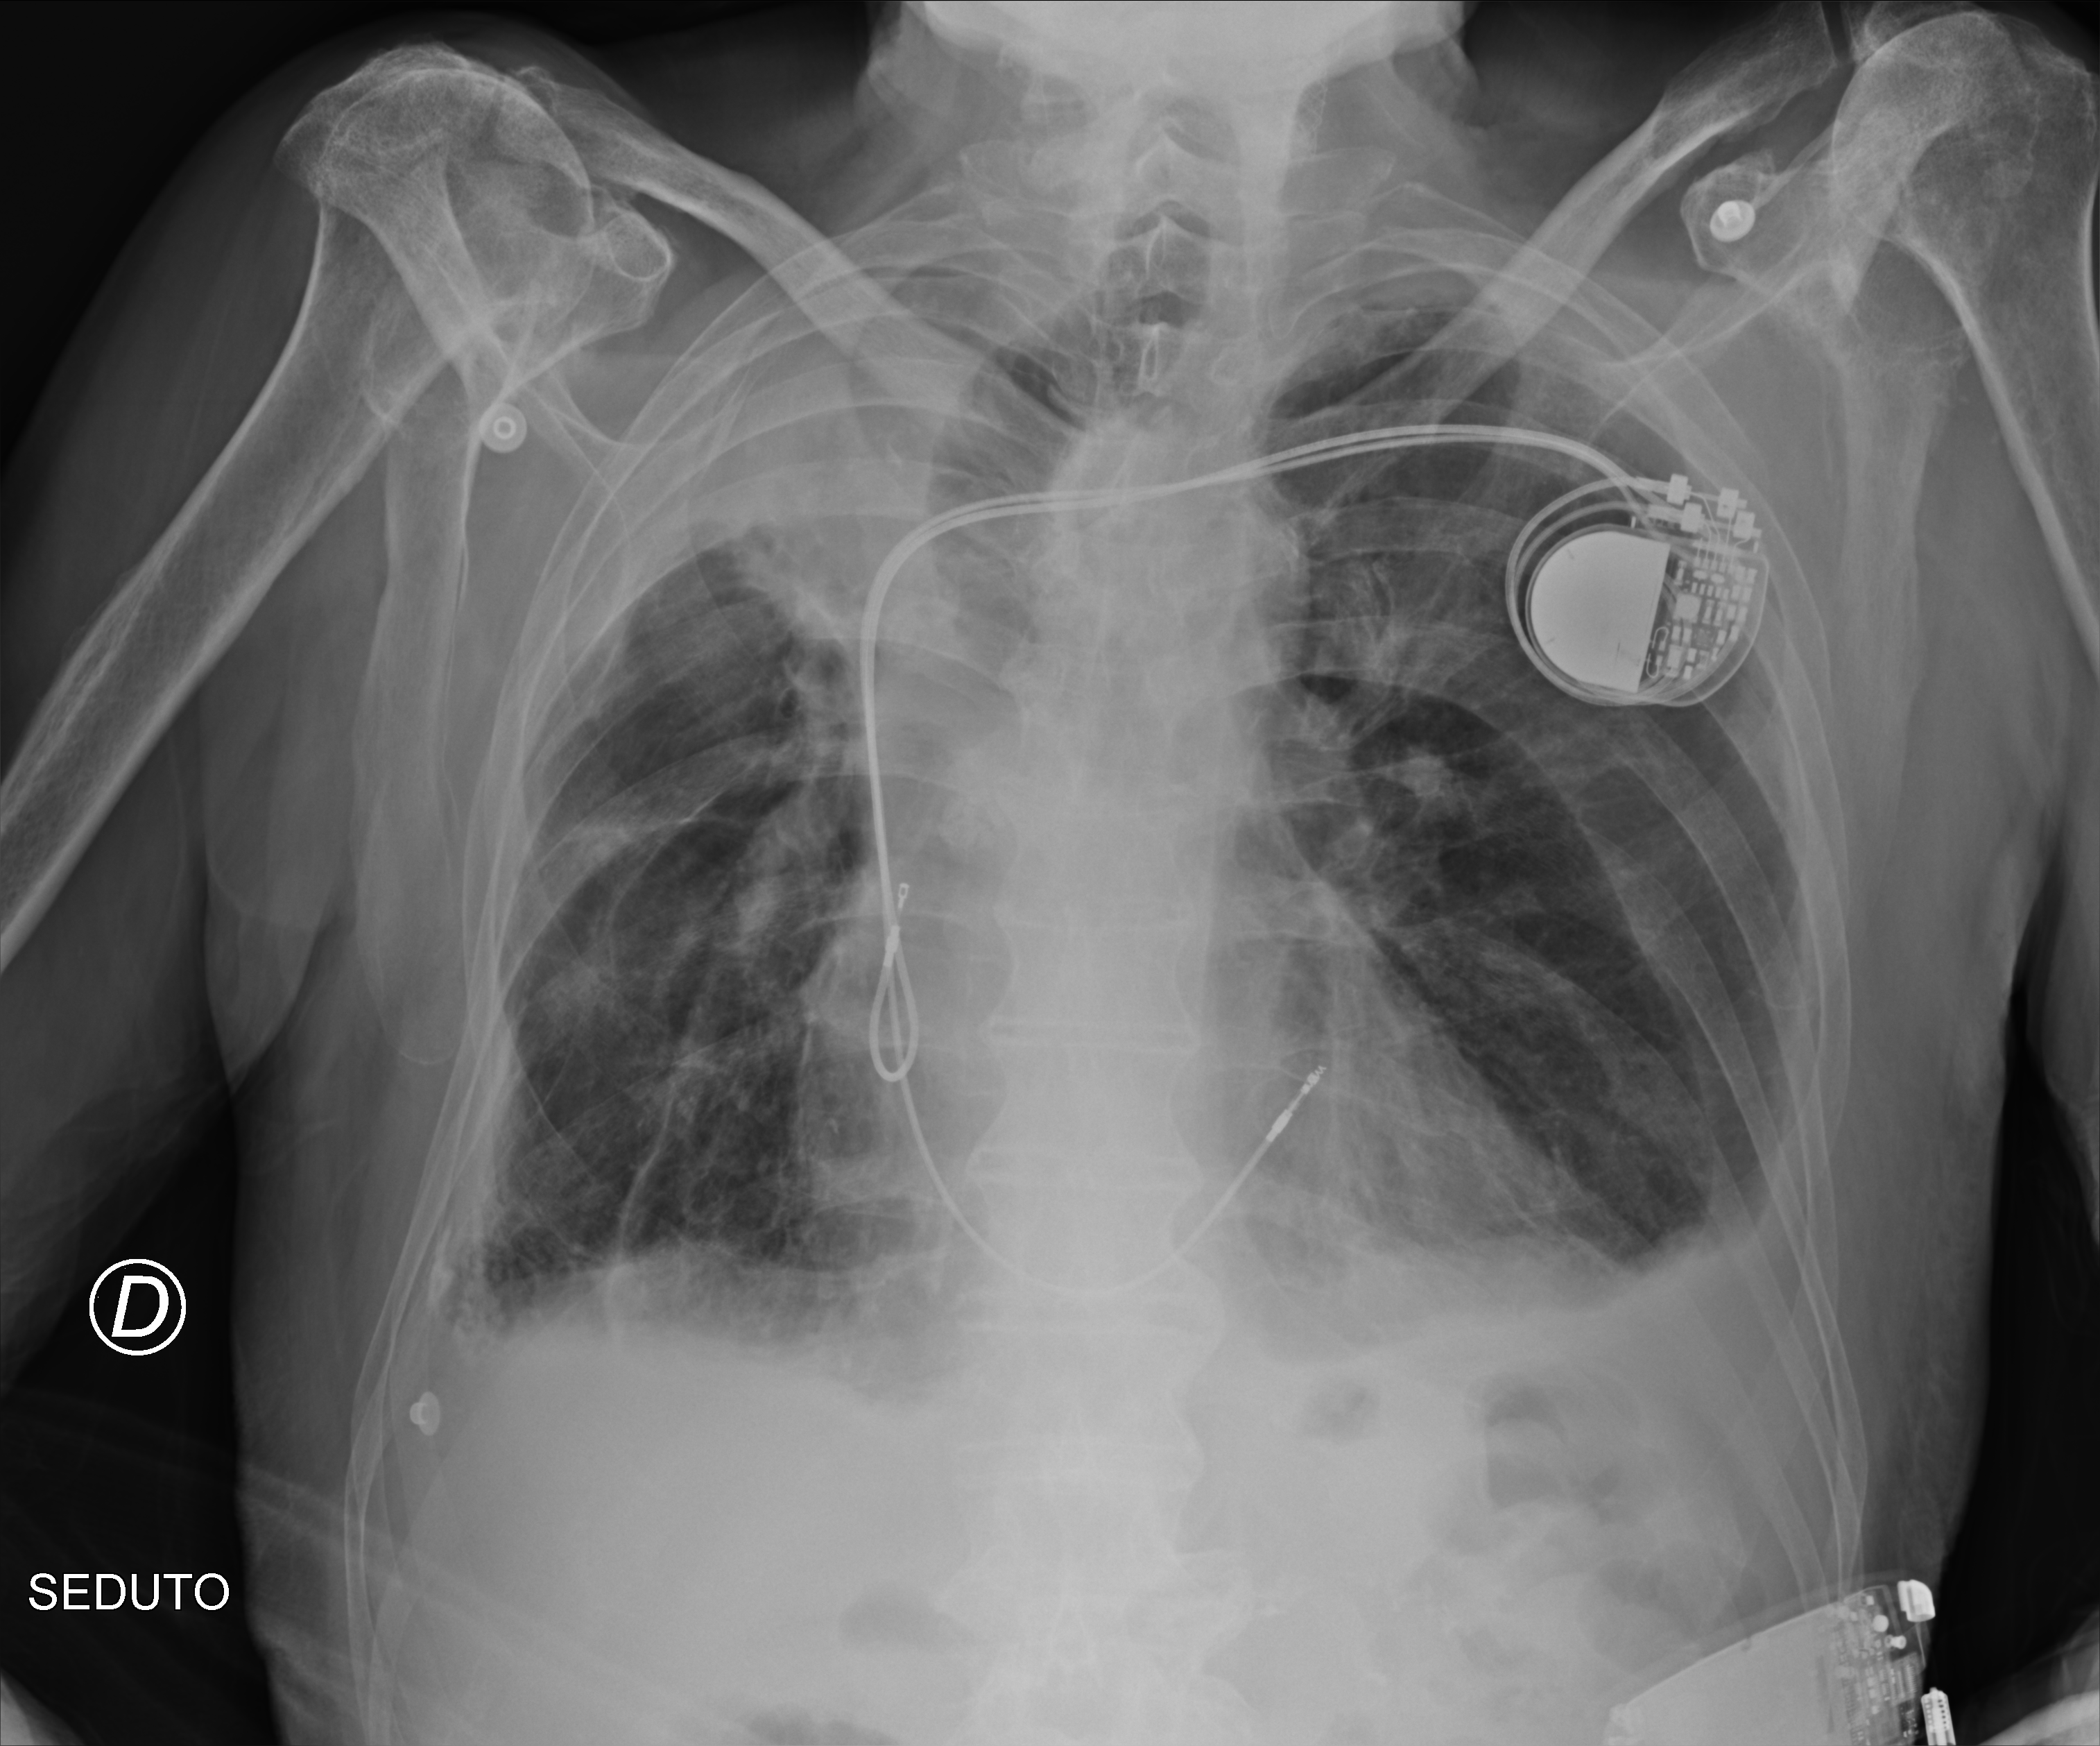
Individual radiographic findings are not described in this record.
CXR, anteroposterior (AP).
The nasopharyngeal swab was negative for SARS-CoV-2.
An abnormal finding was recorded.